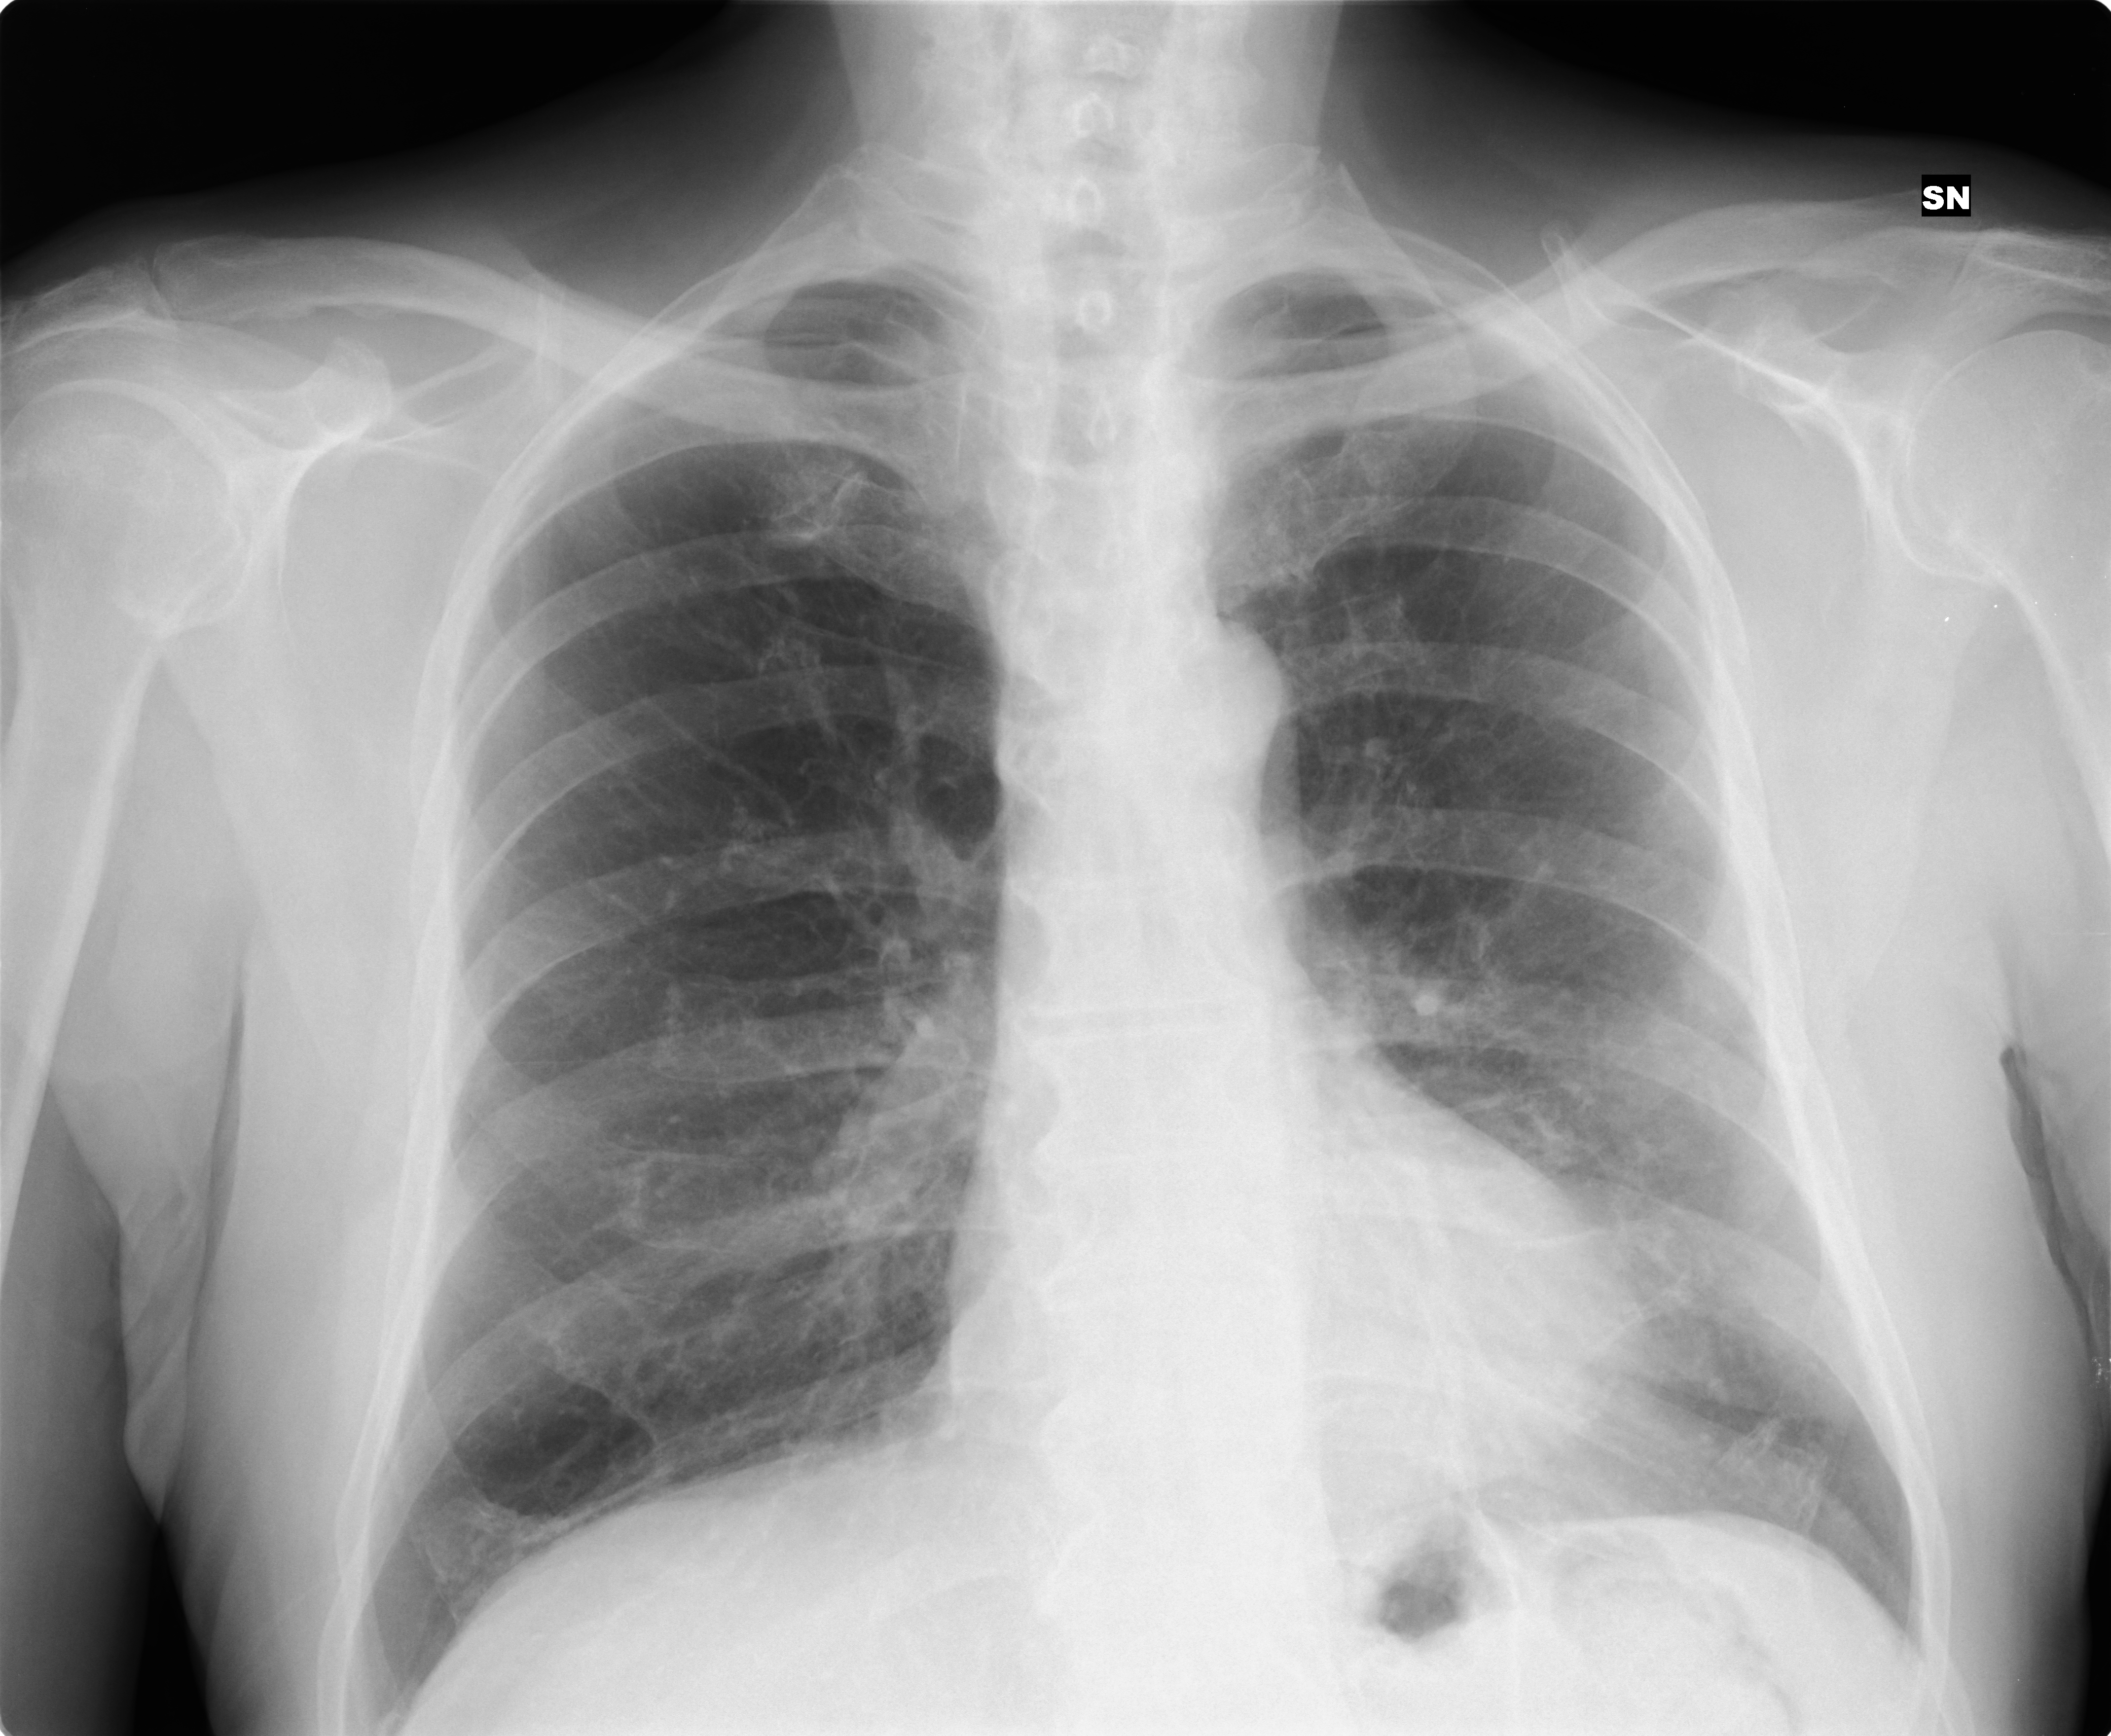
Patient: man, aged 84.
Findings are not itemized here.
Chest X-ray (CXR).
The patient tested positive for COVID-19 on a nasopharyngeal swab.
On radiologist review, at least one radiological finding was present.